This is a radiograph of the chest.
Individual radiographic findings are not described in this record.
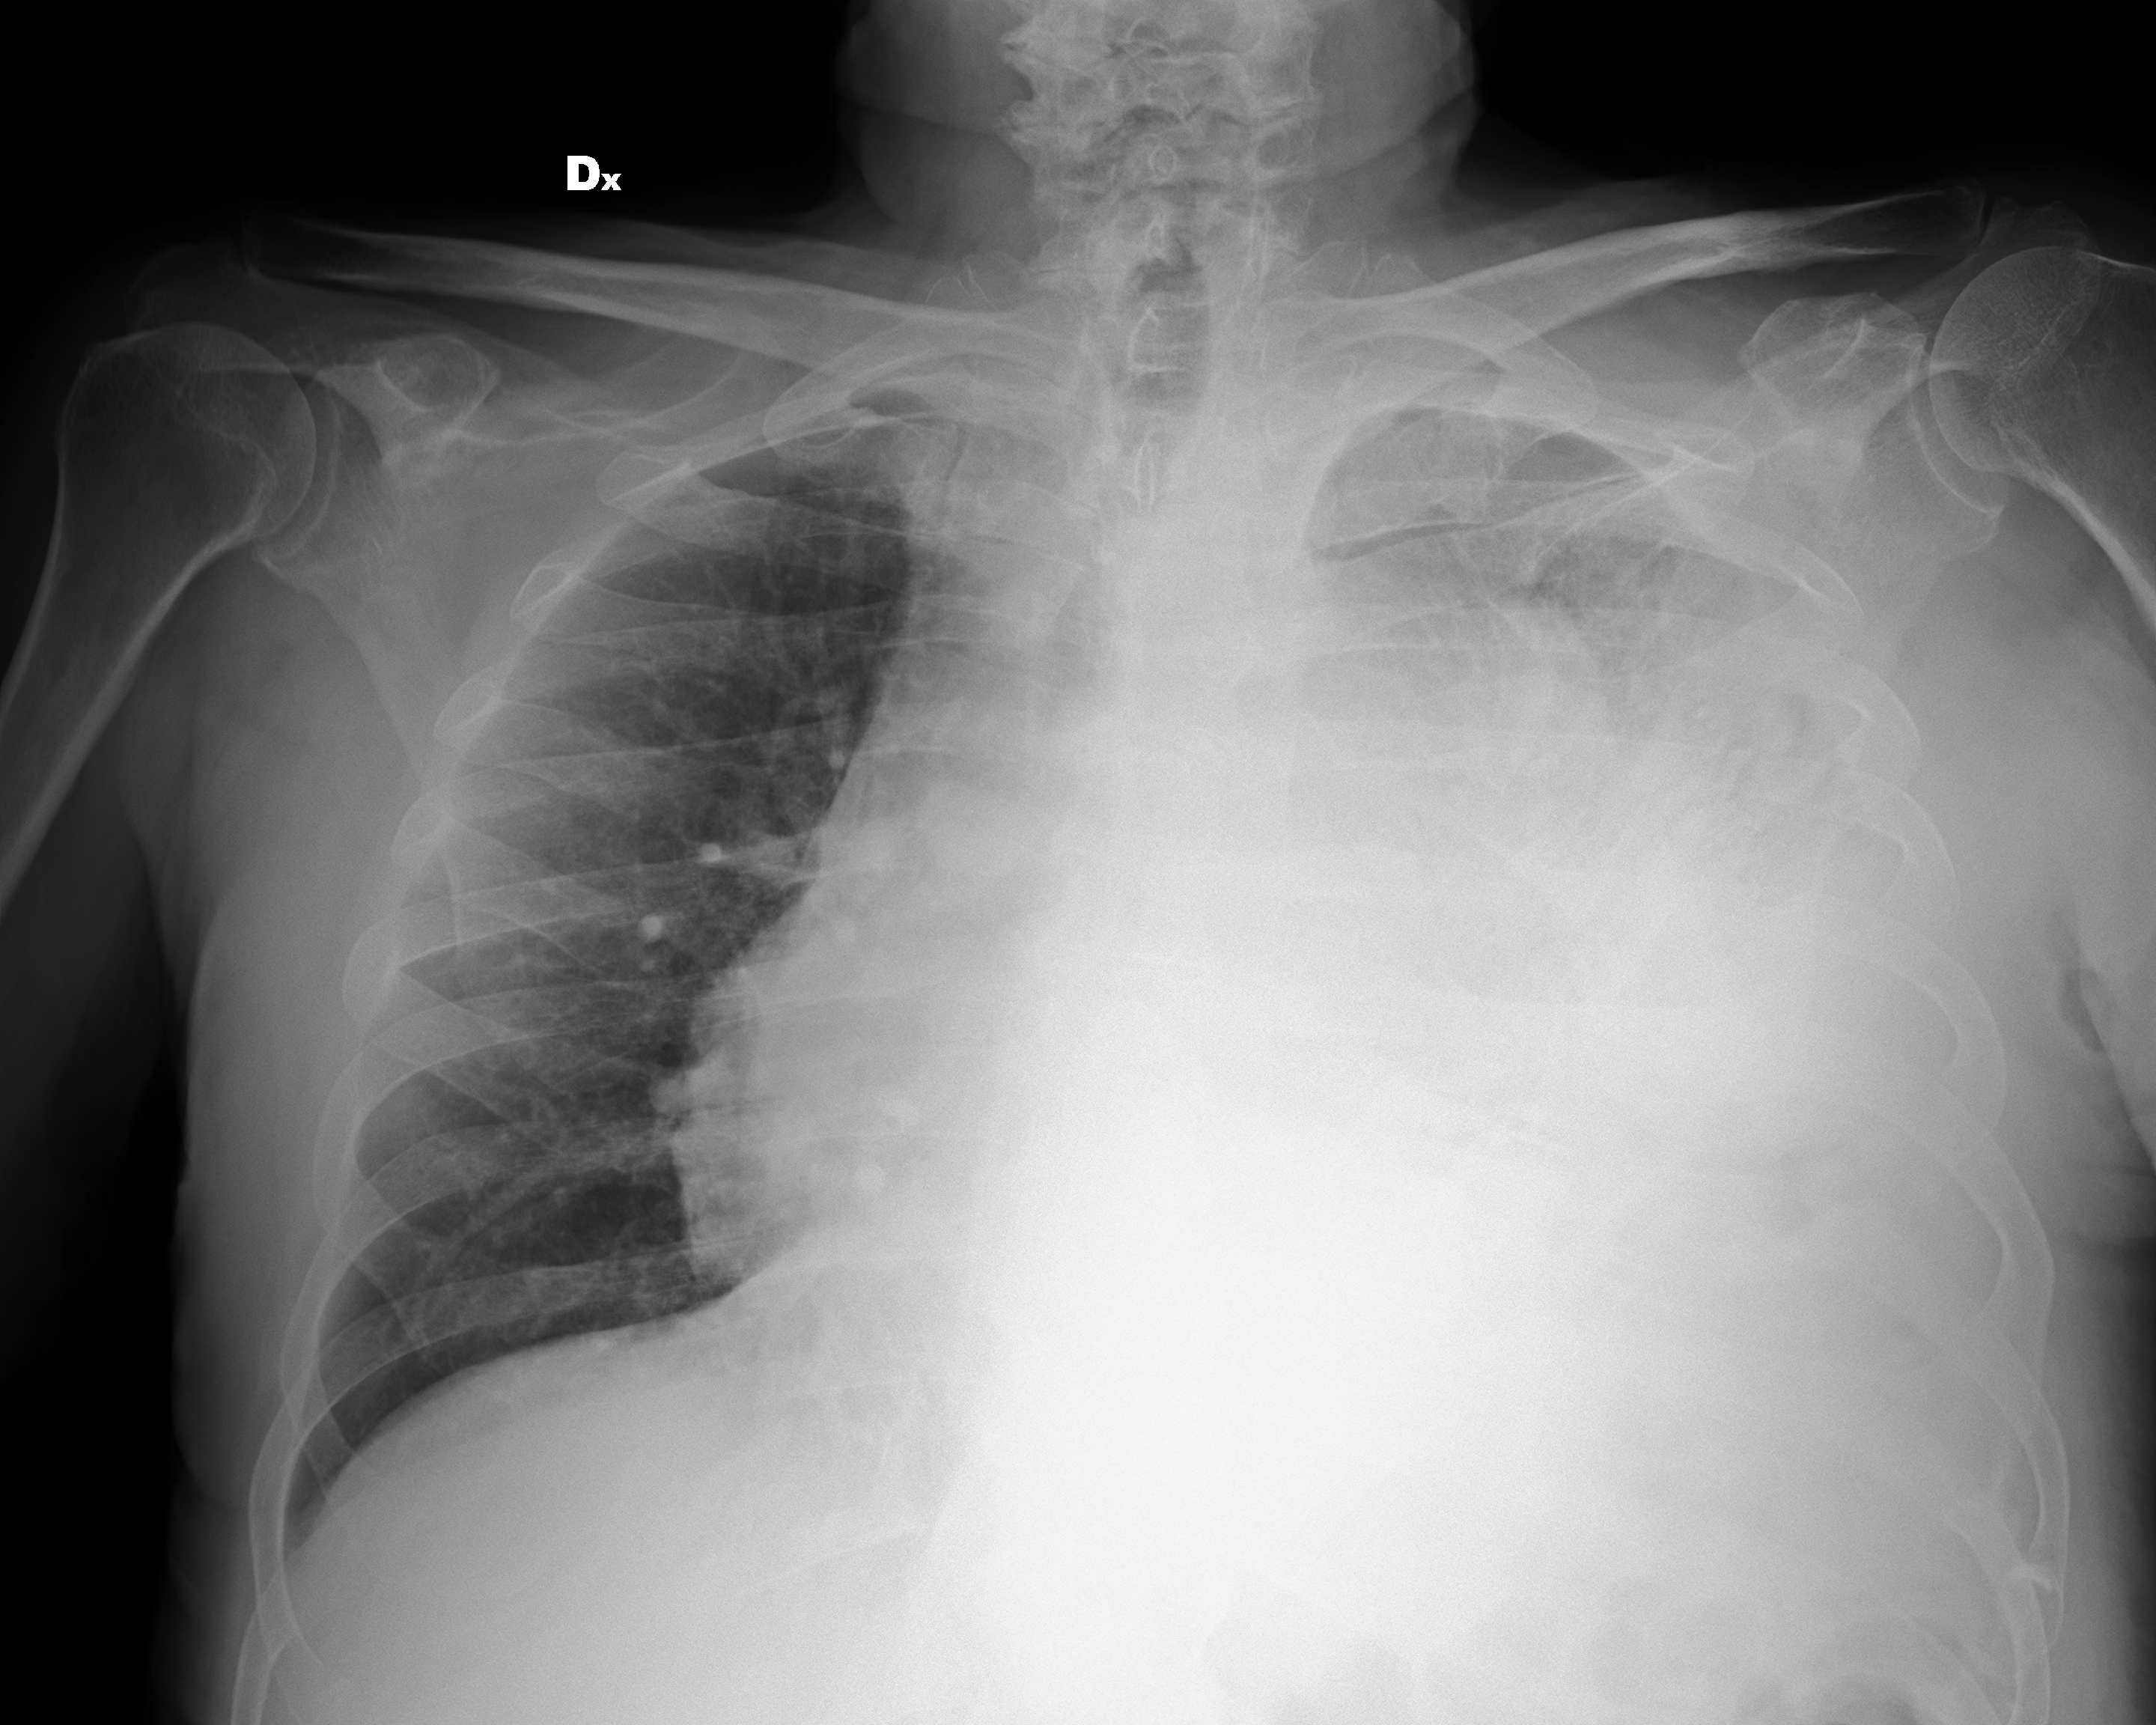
COVID-19 swab result:
Positive (virus detected).